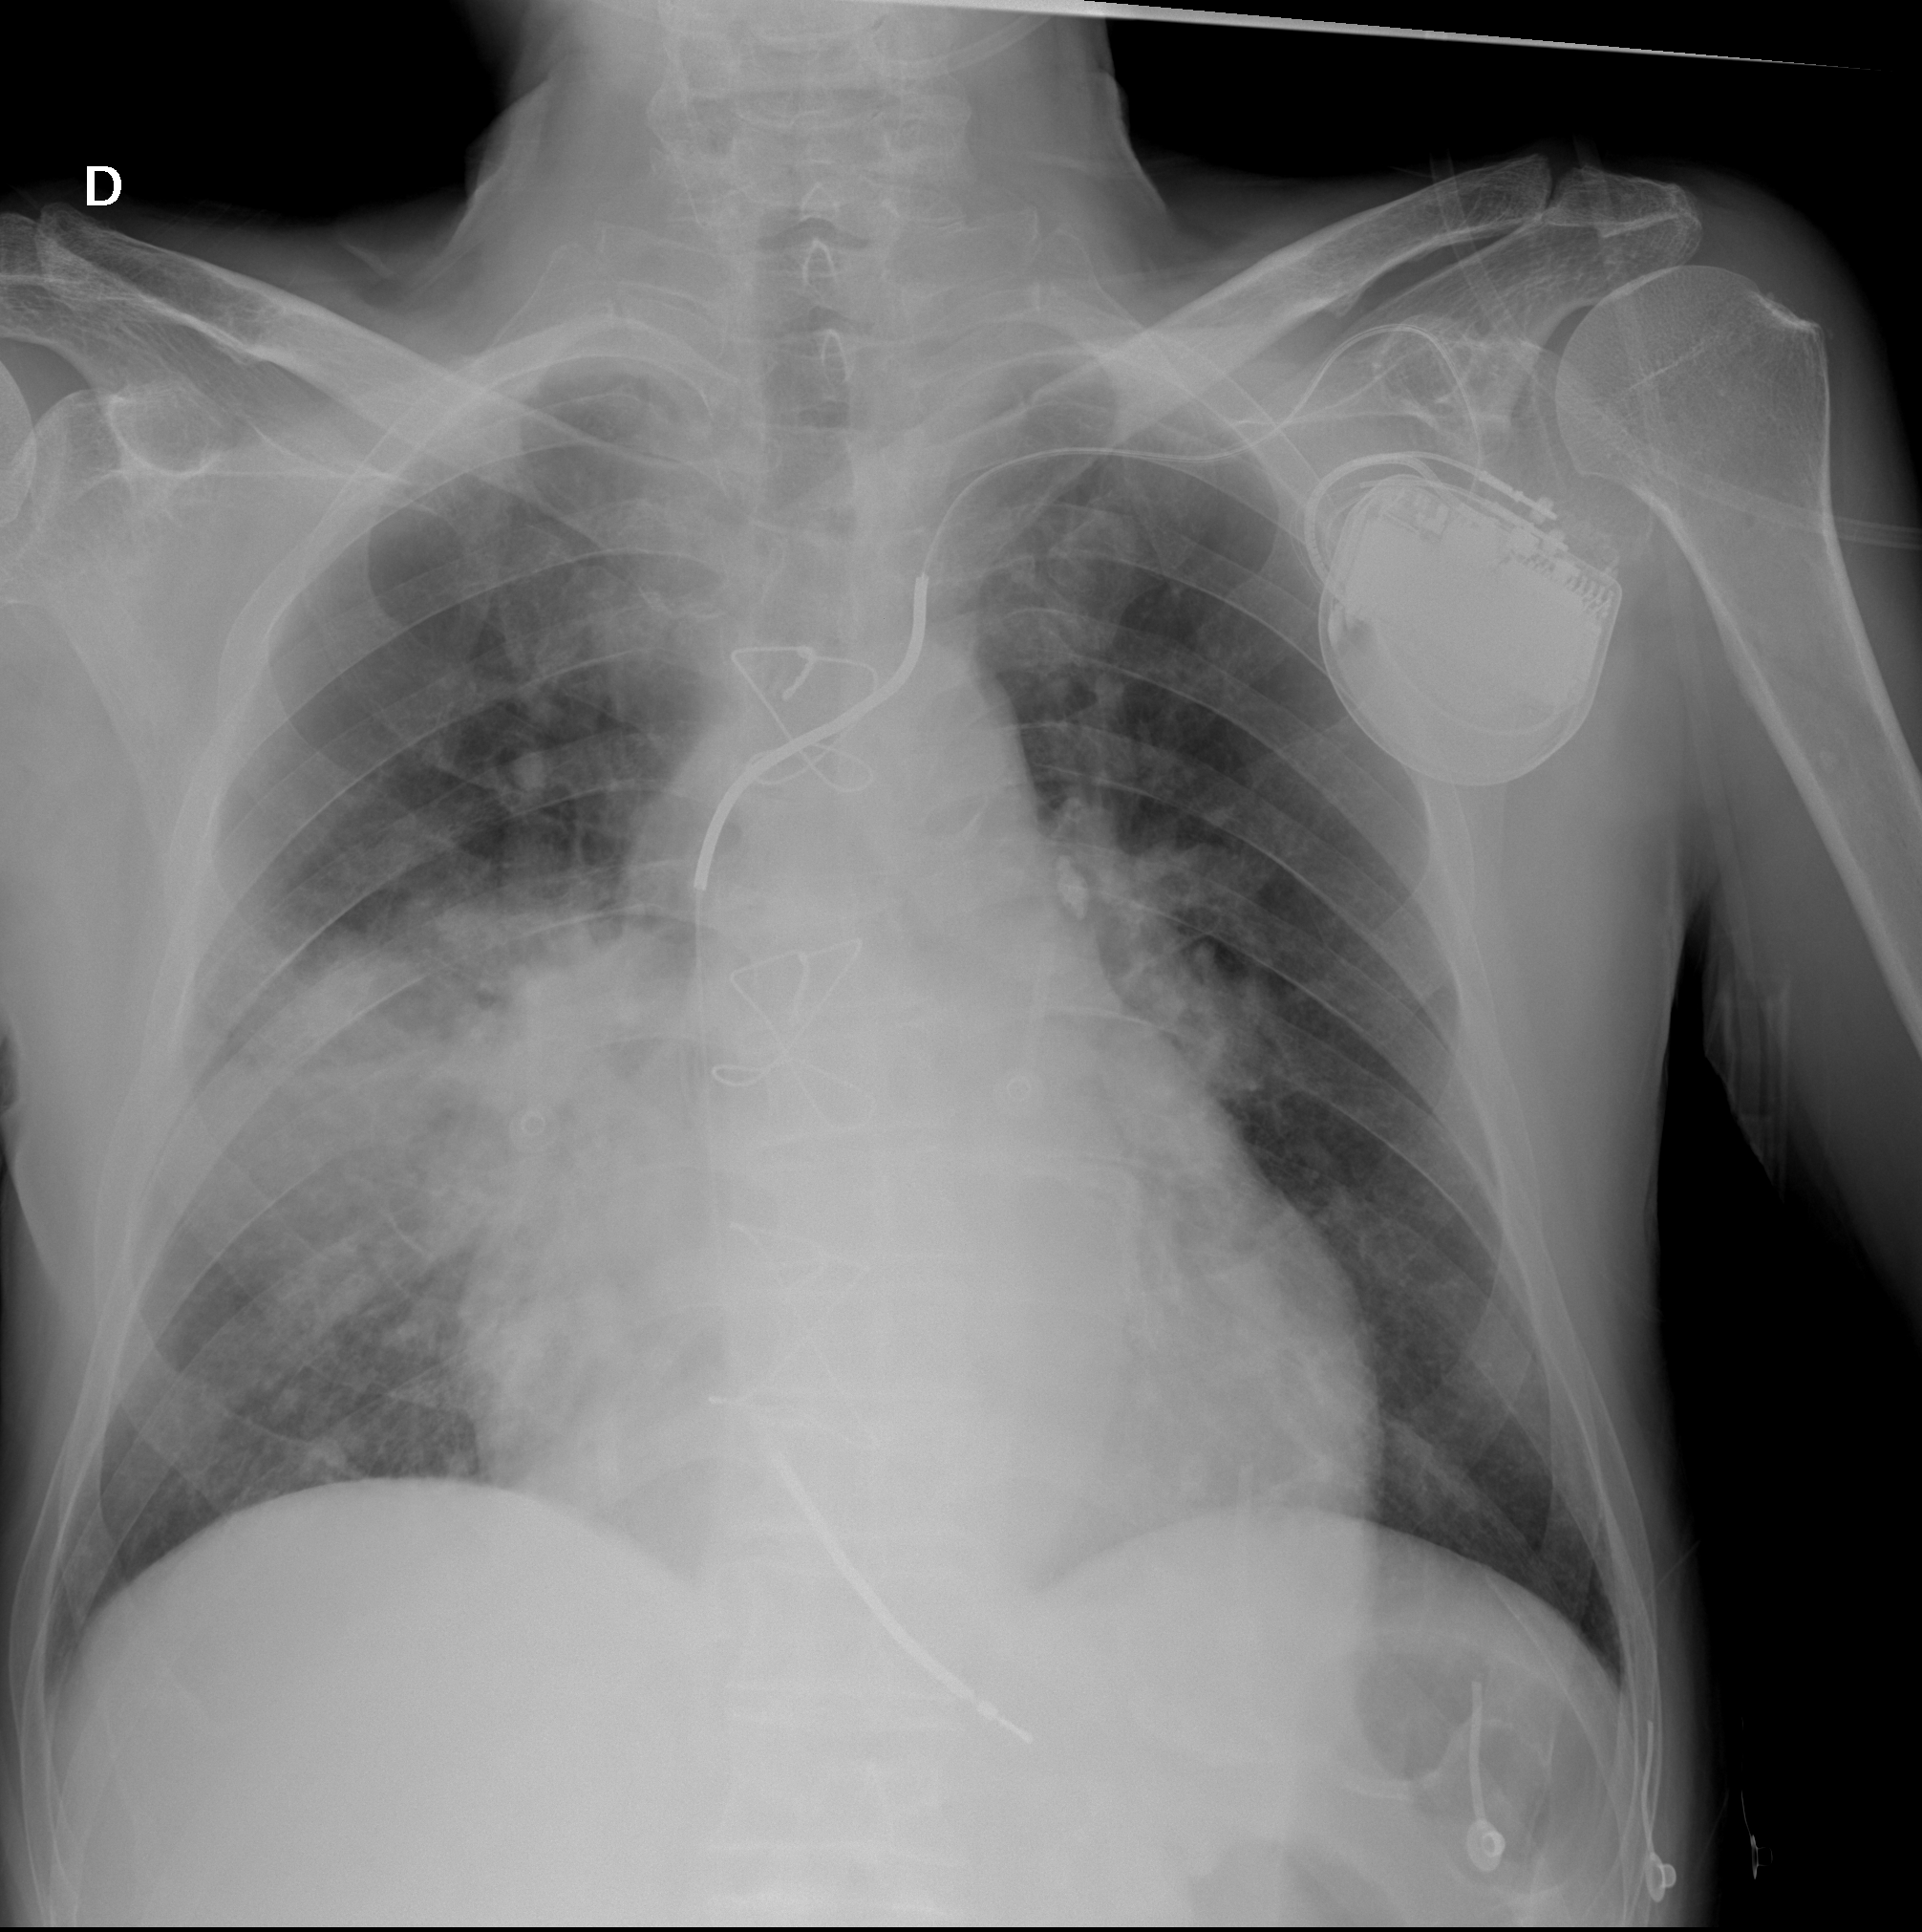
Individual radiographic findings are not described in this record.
Radiograph of the thorax, AP projection.
The nasopharyngeal swab was negative for SARS-CoV-2.
An abnormal finding was recorded.